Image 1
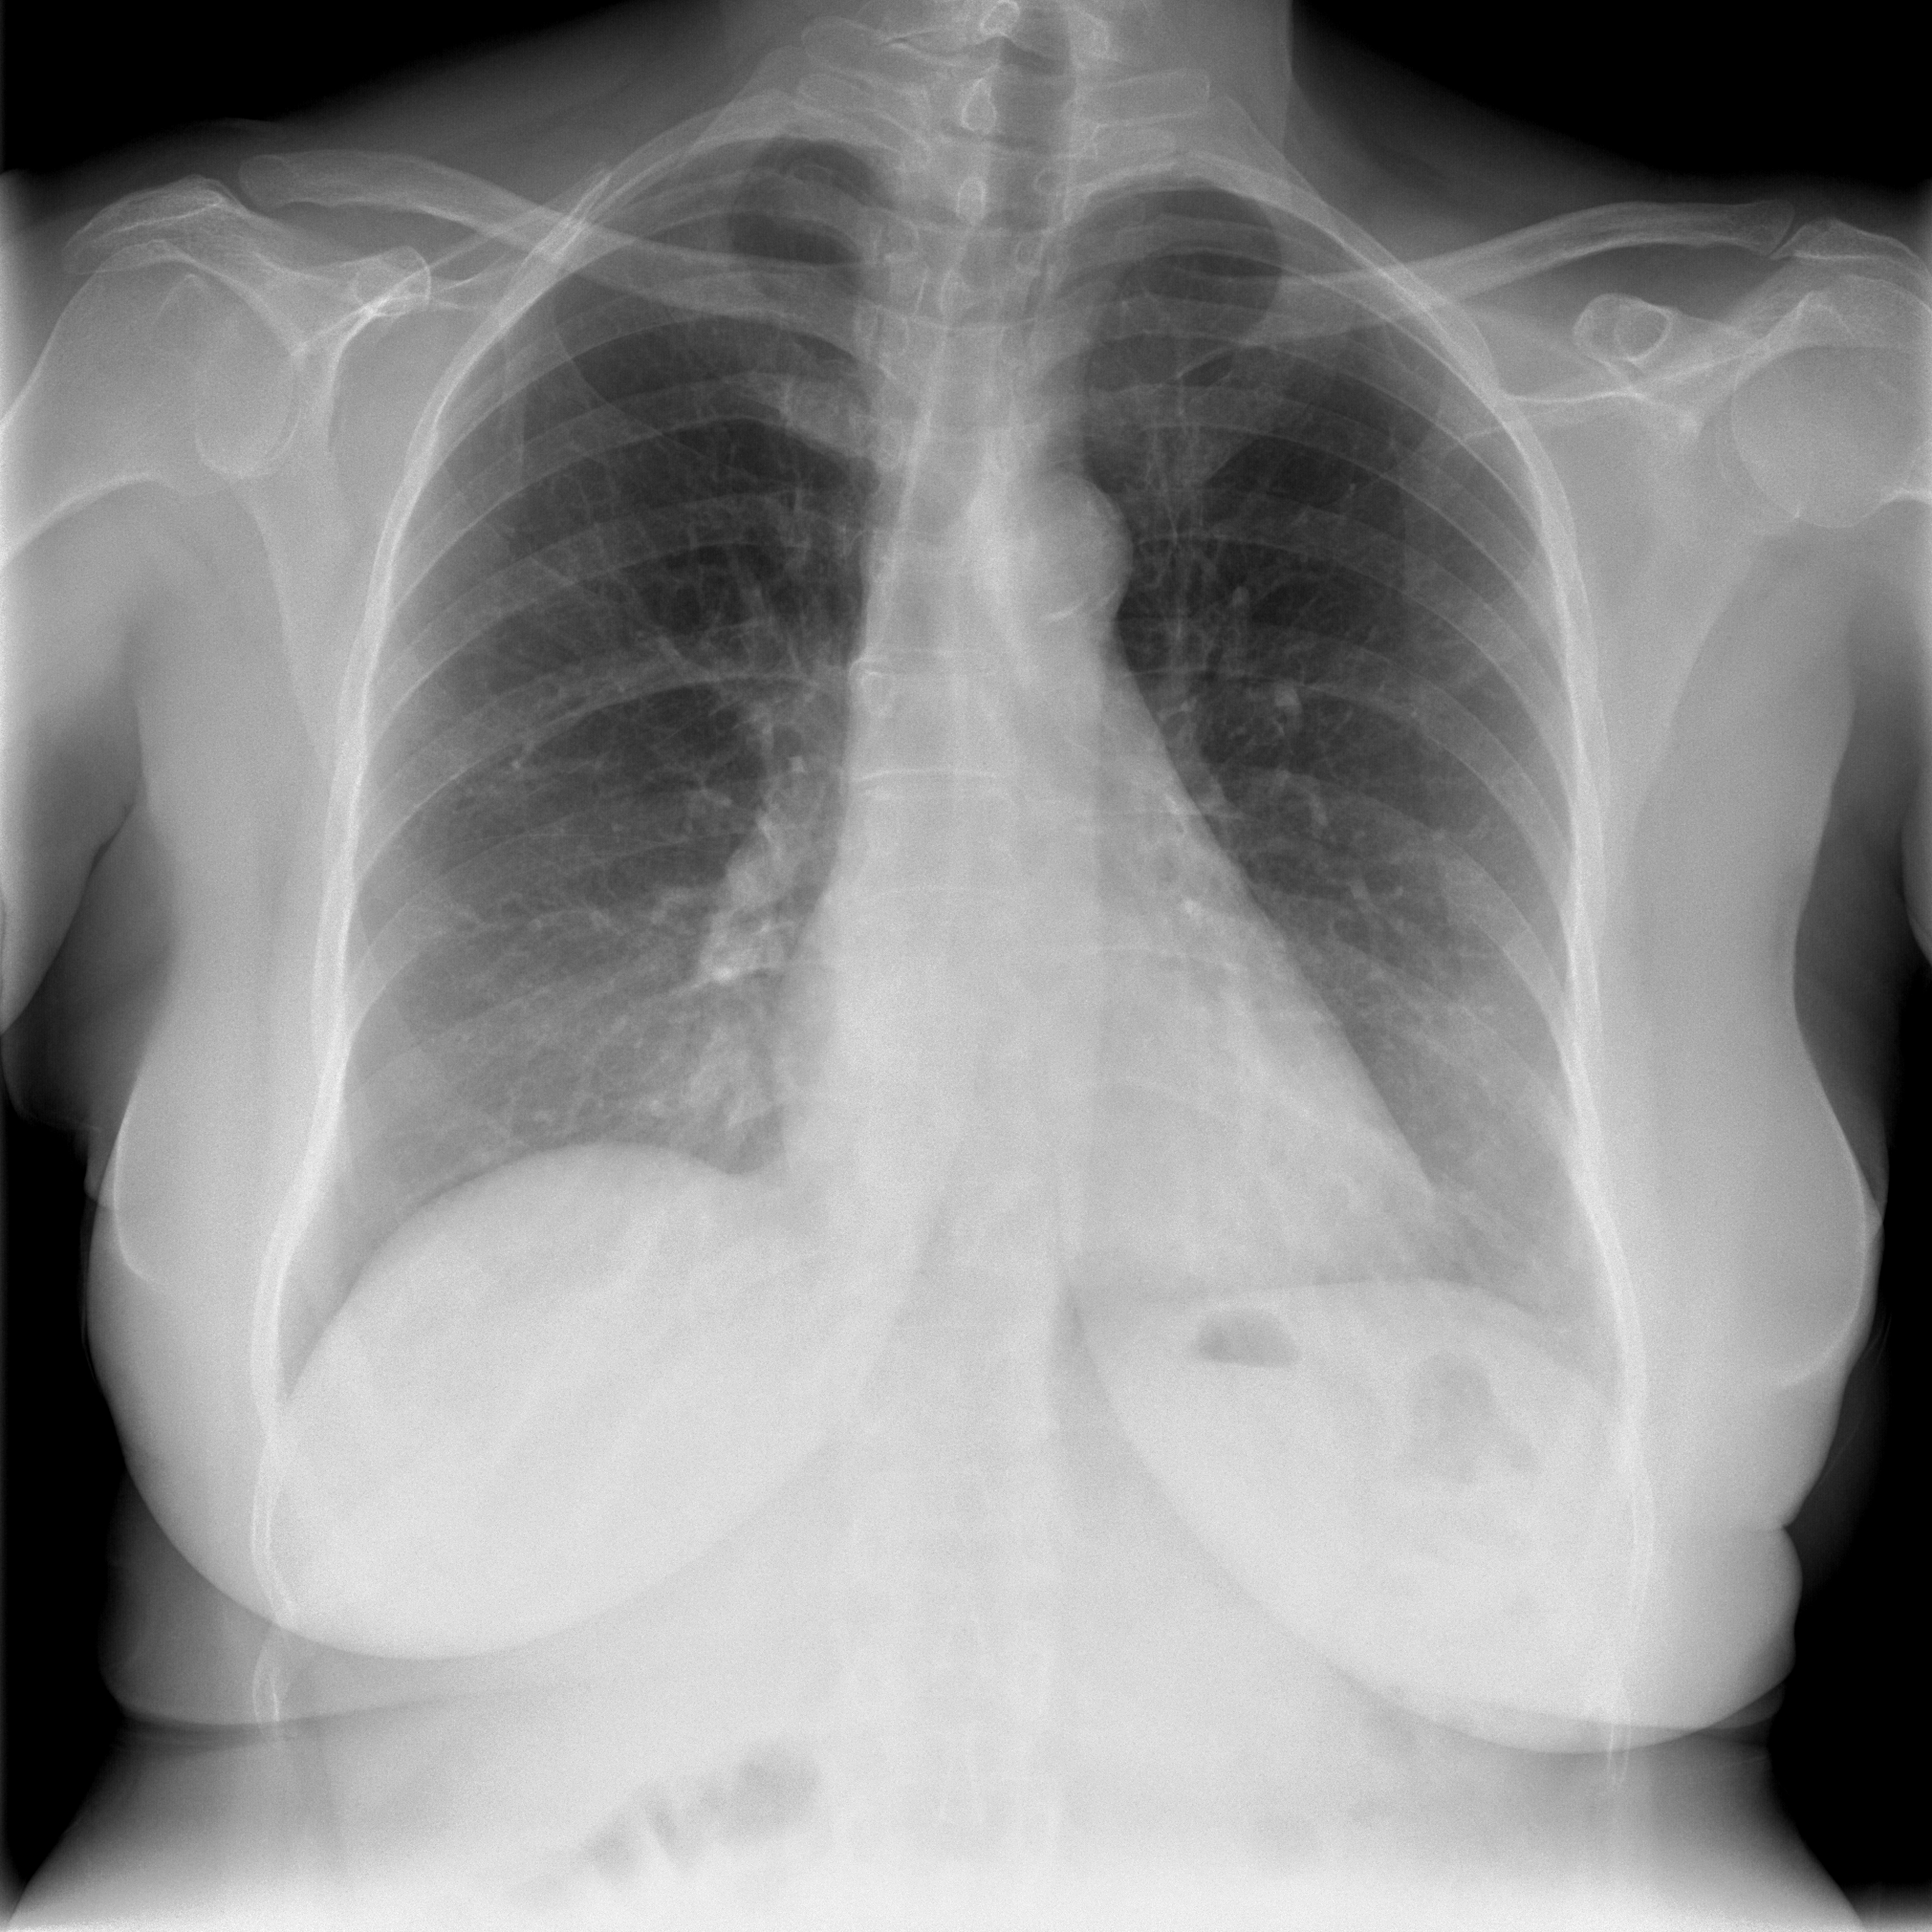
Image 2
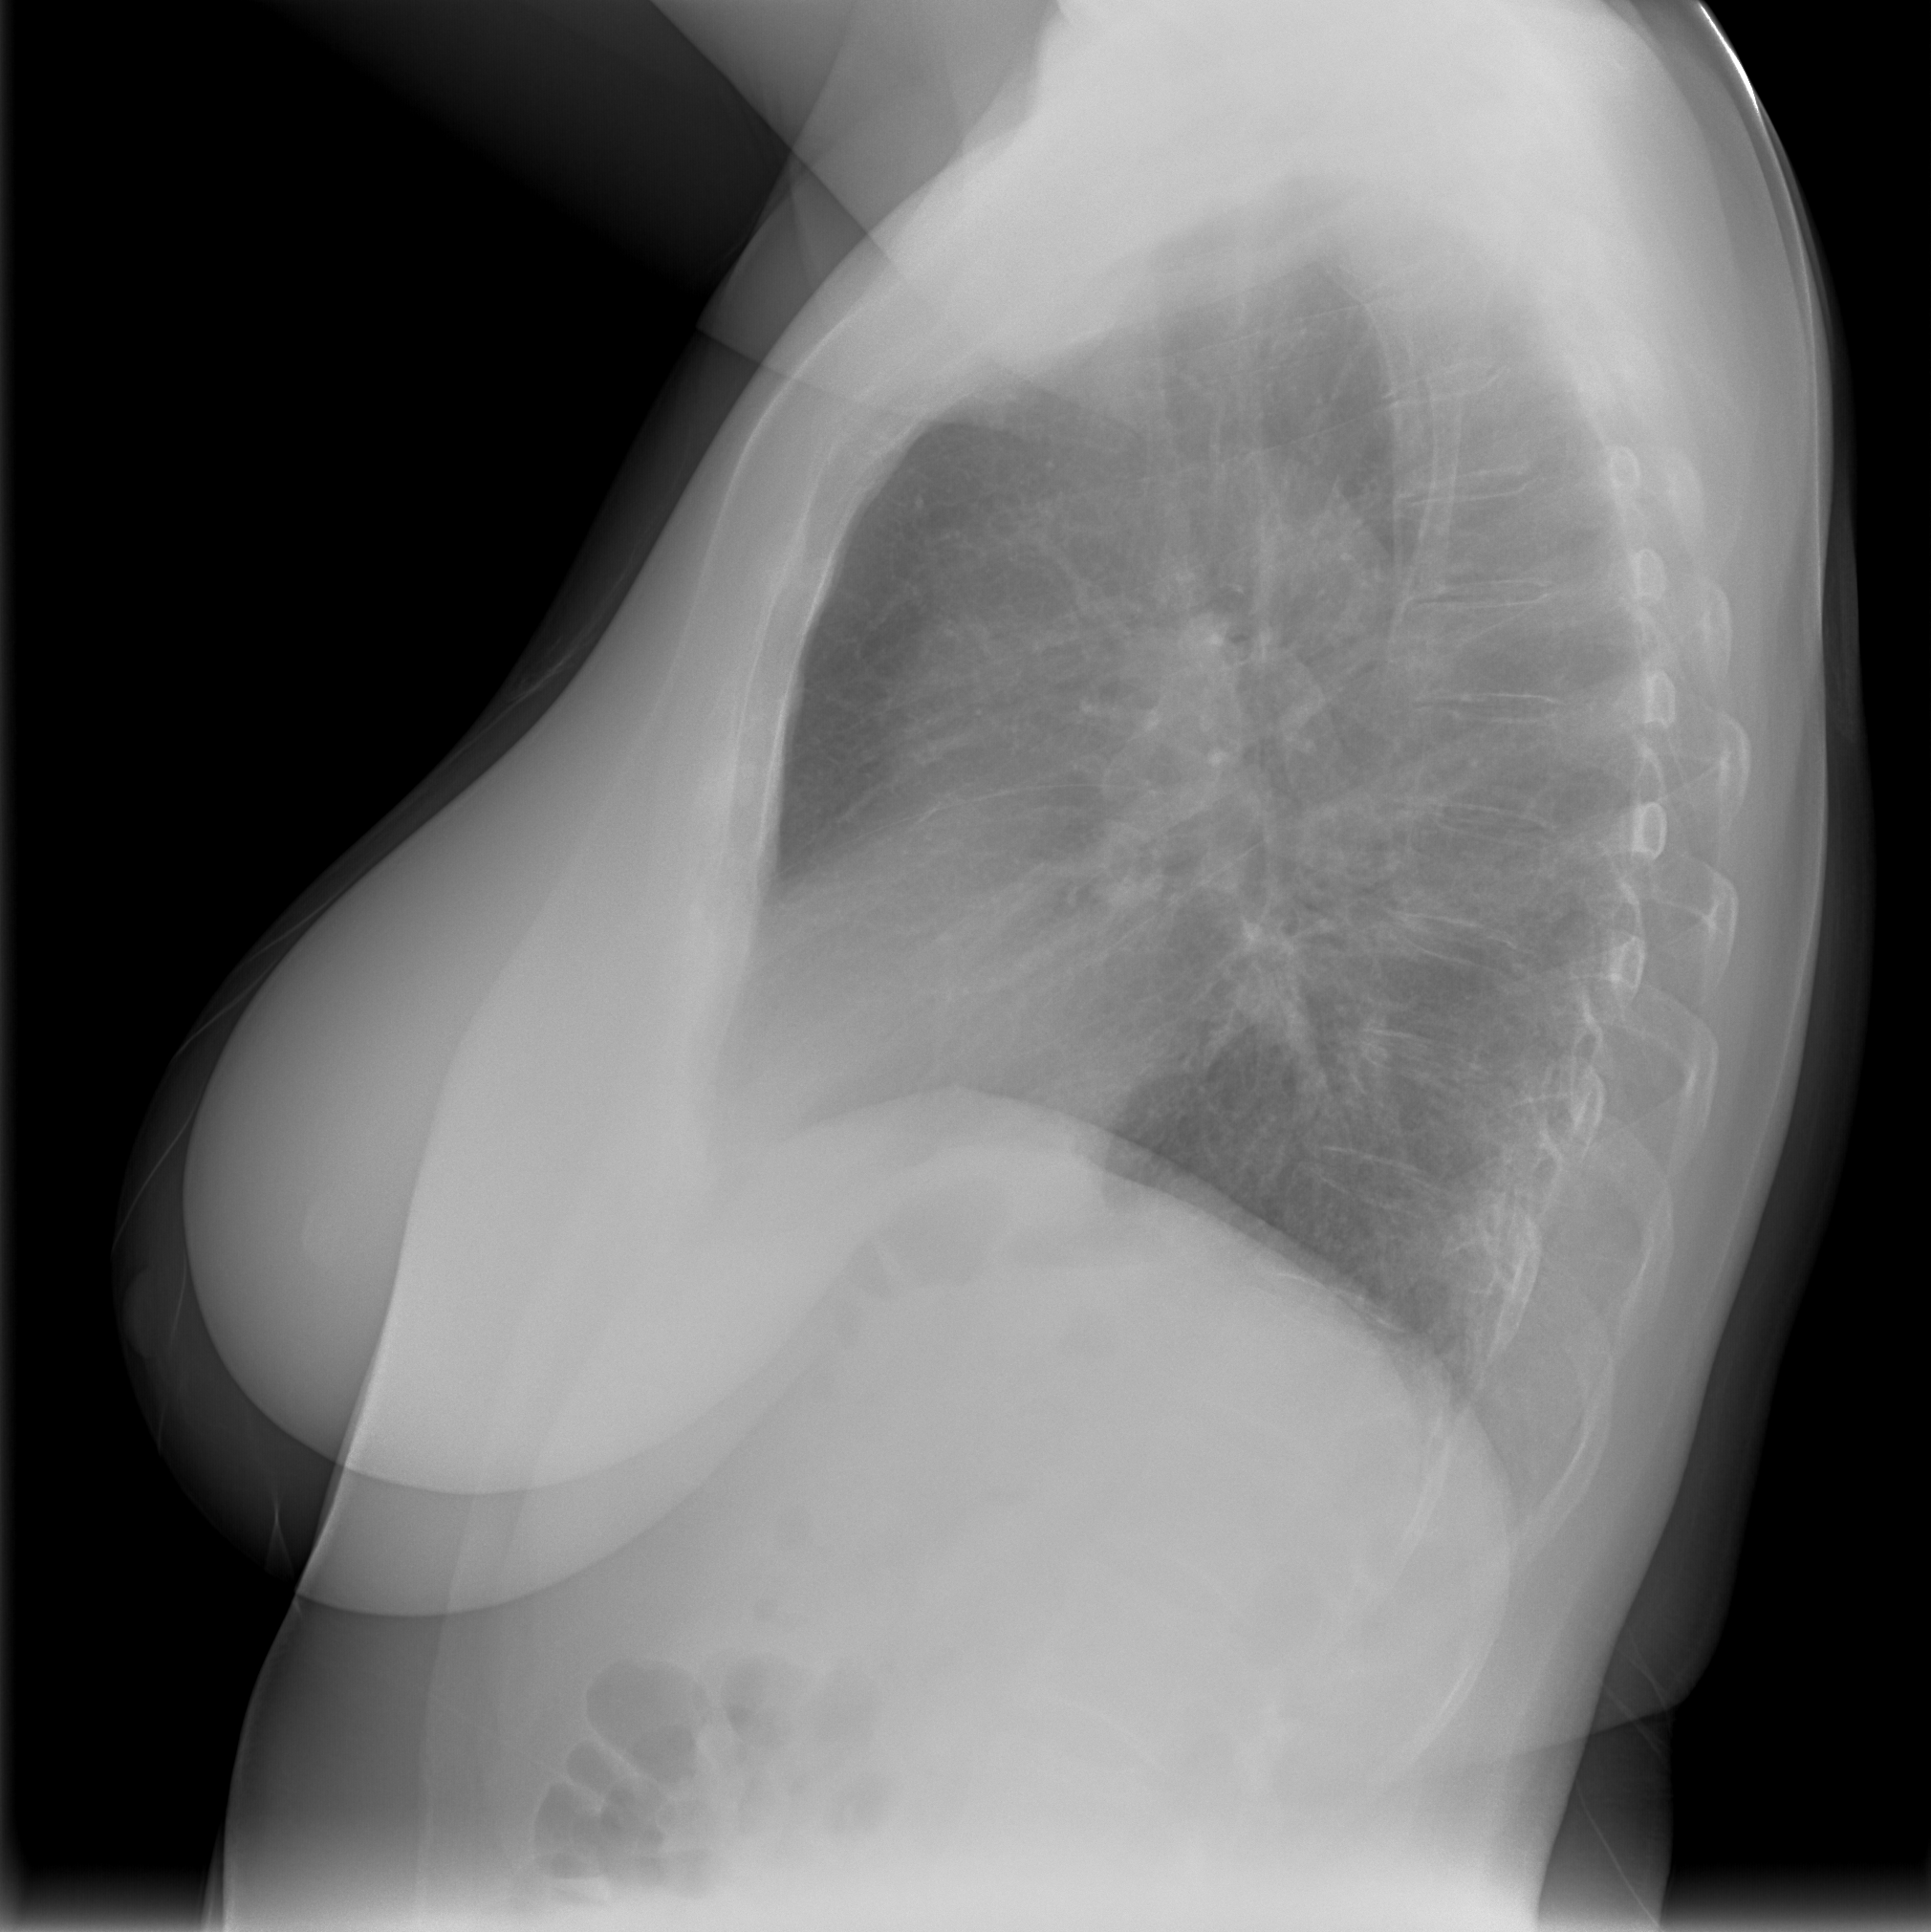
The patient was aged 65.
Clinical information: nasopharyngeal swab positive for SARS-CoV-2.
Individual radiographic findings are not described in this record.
Examination: CXR
Projection: PA (Image 1), lateral (Image 2)
Sex: female
Recorded assessment: abnormal (finding recorded)